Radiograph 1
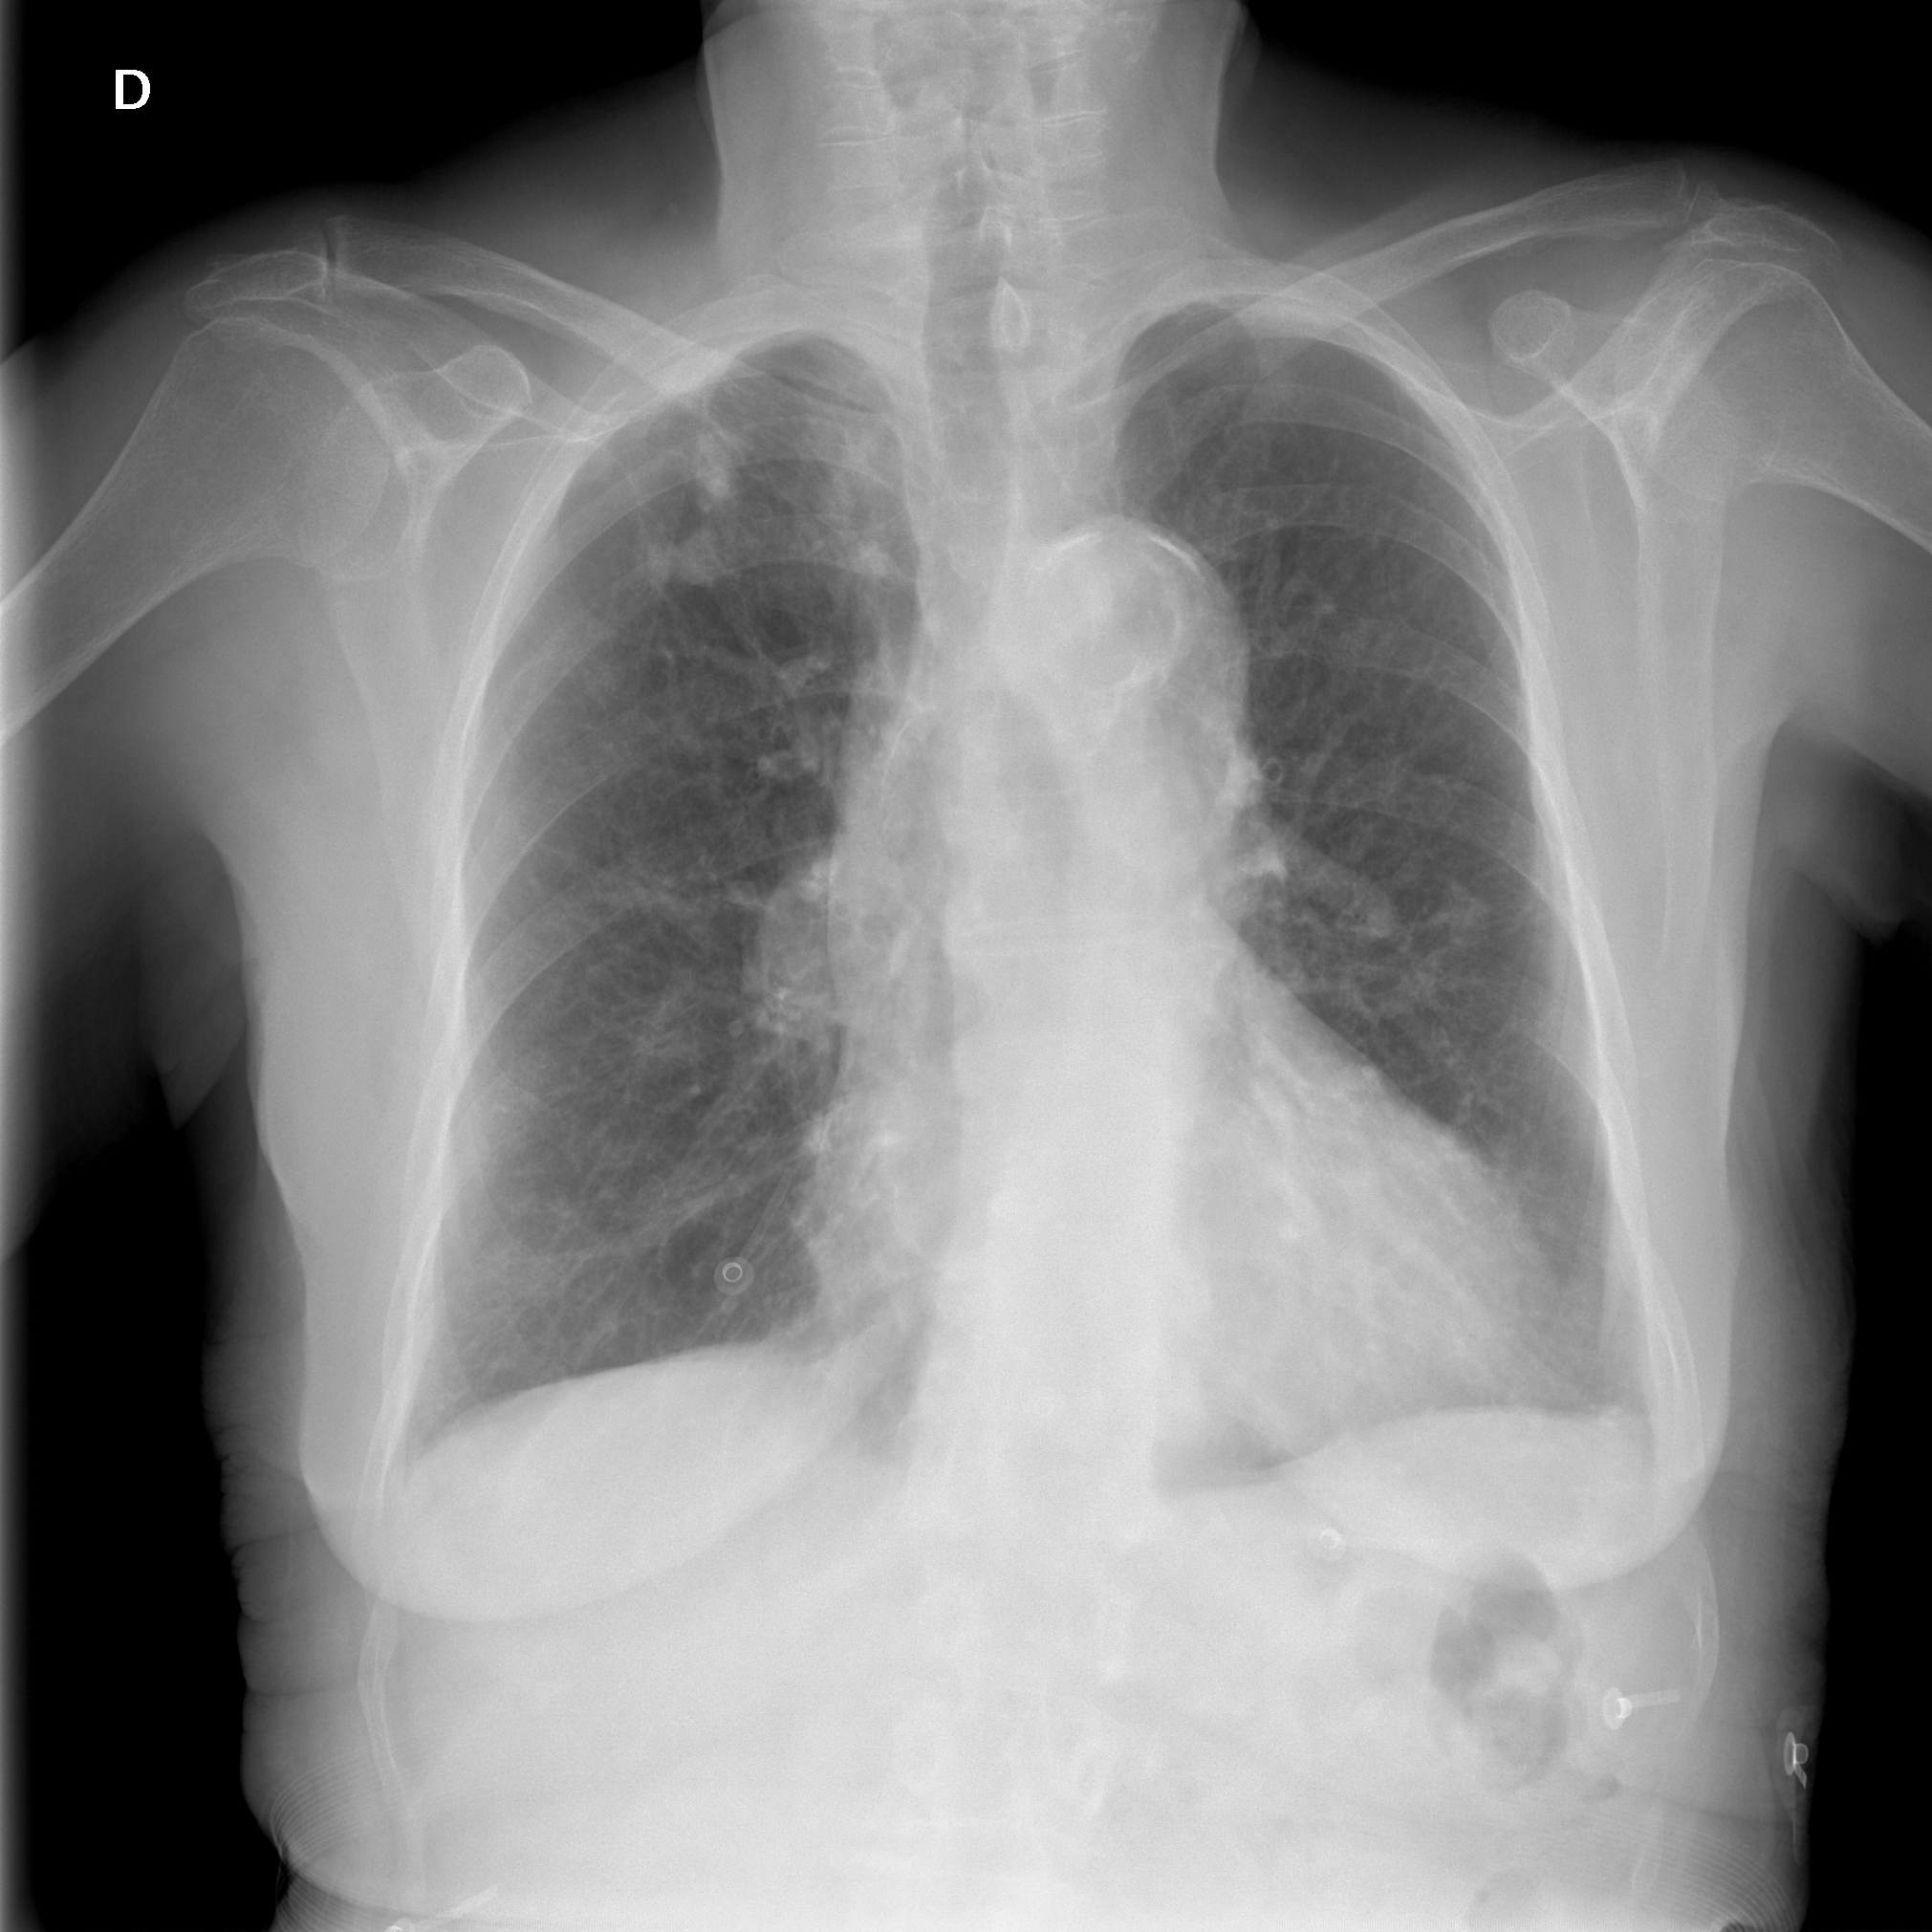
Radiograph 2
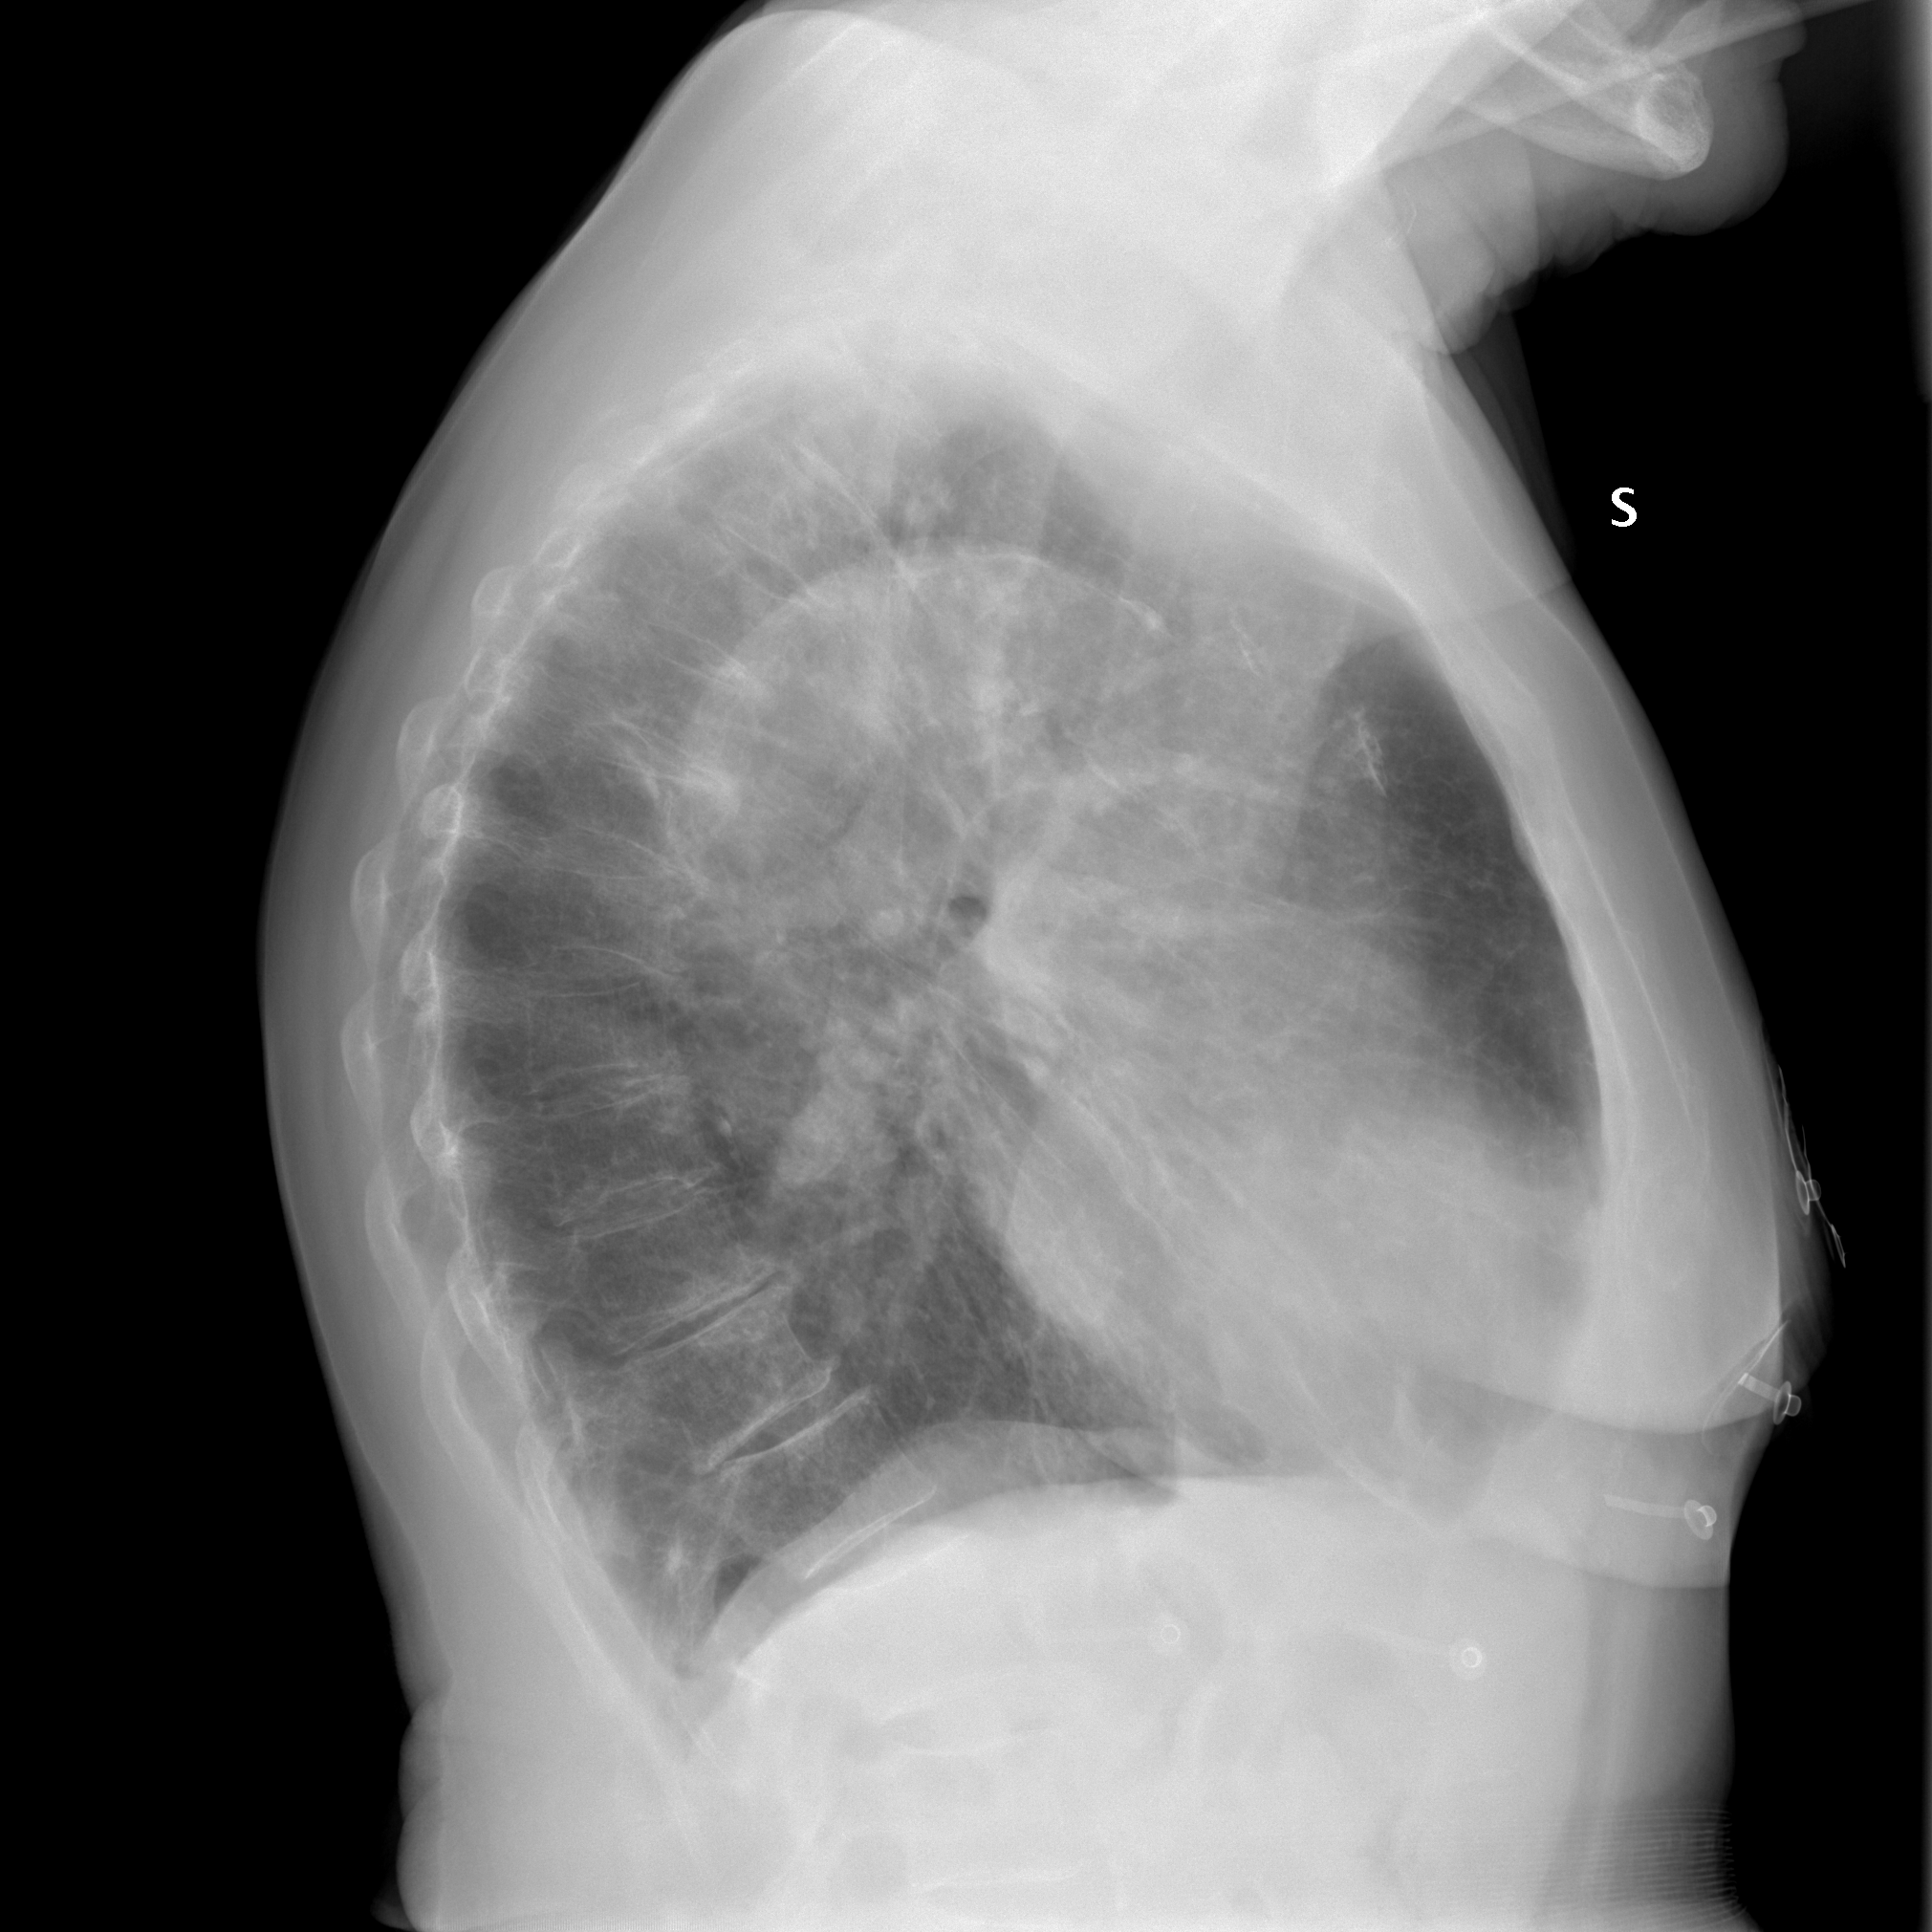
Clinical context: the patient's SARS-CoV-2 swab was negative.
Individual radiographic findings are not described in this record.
Chest X-ray, two images: PA (Radiograph 1), lateral (Radiograph 2).
A radiological abnormality was recorded.